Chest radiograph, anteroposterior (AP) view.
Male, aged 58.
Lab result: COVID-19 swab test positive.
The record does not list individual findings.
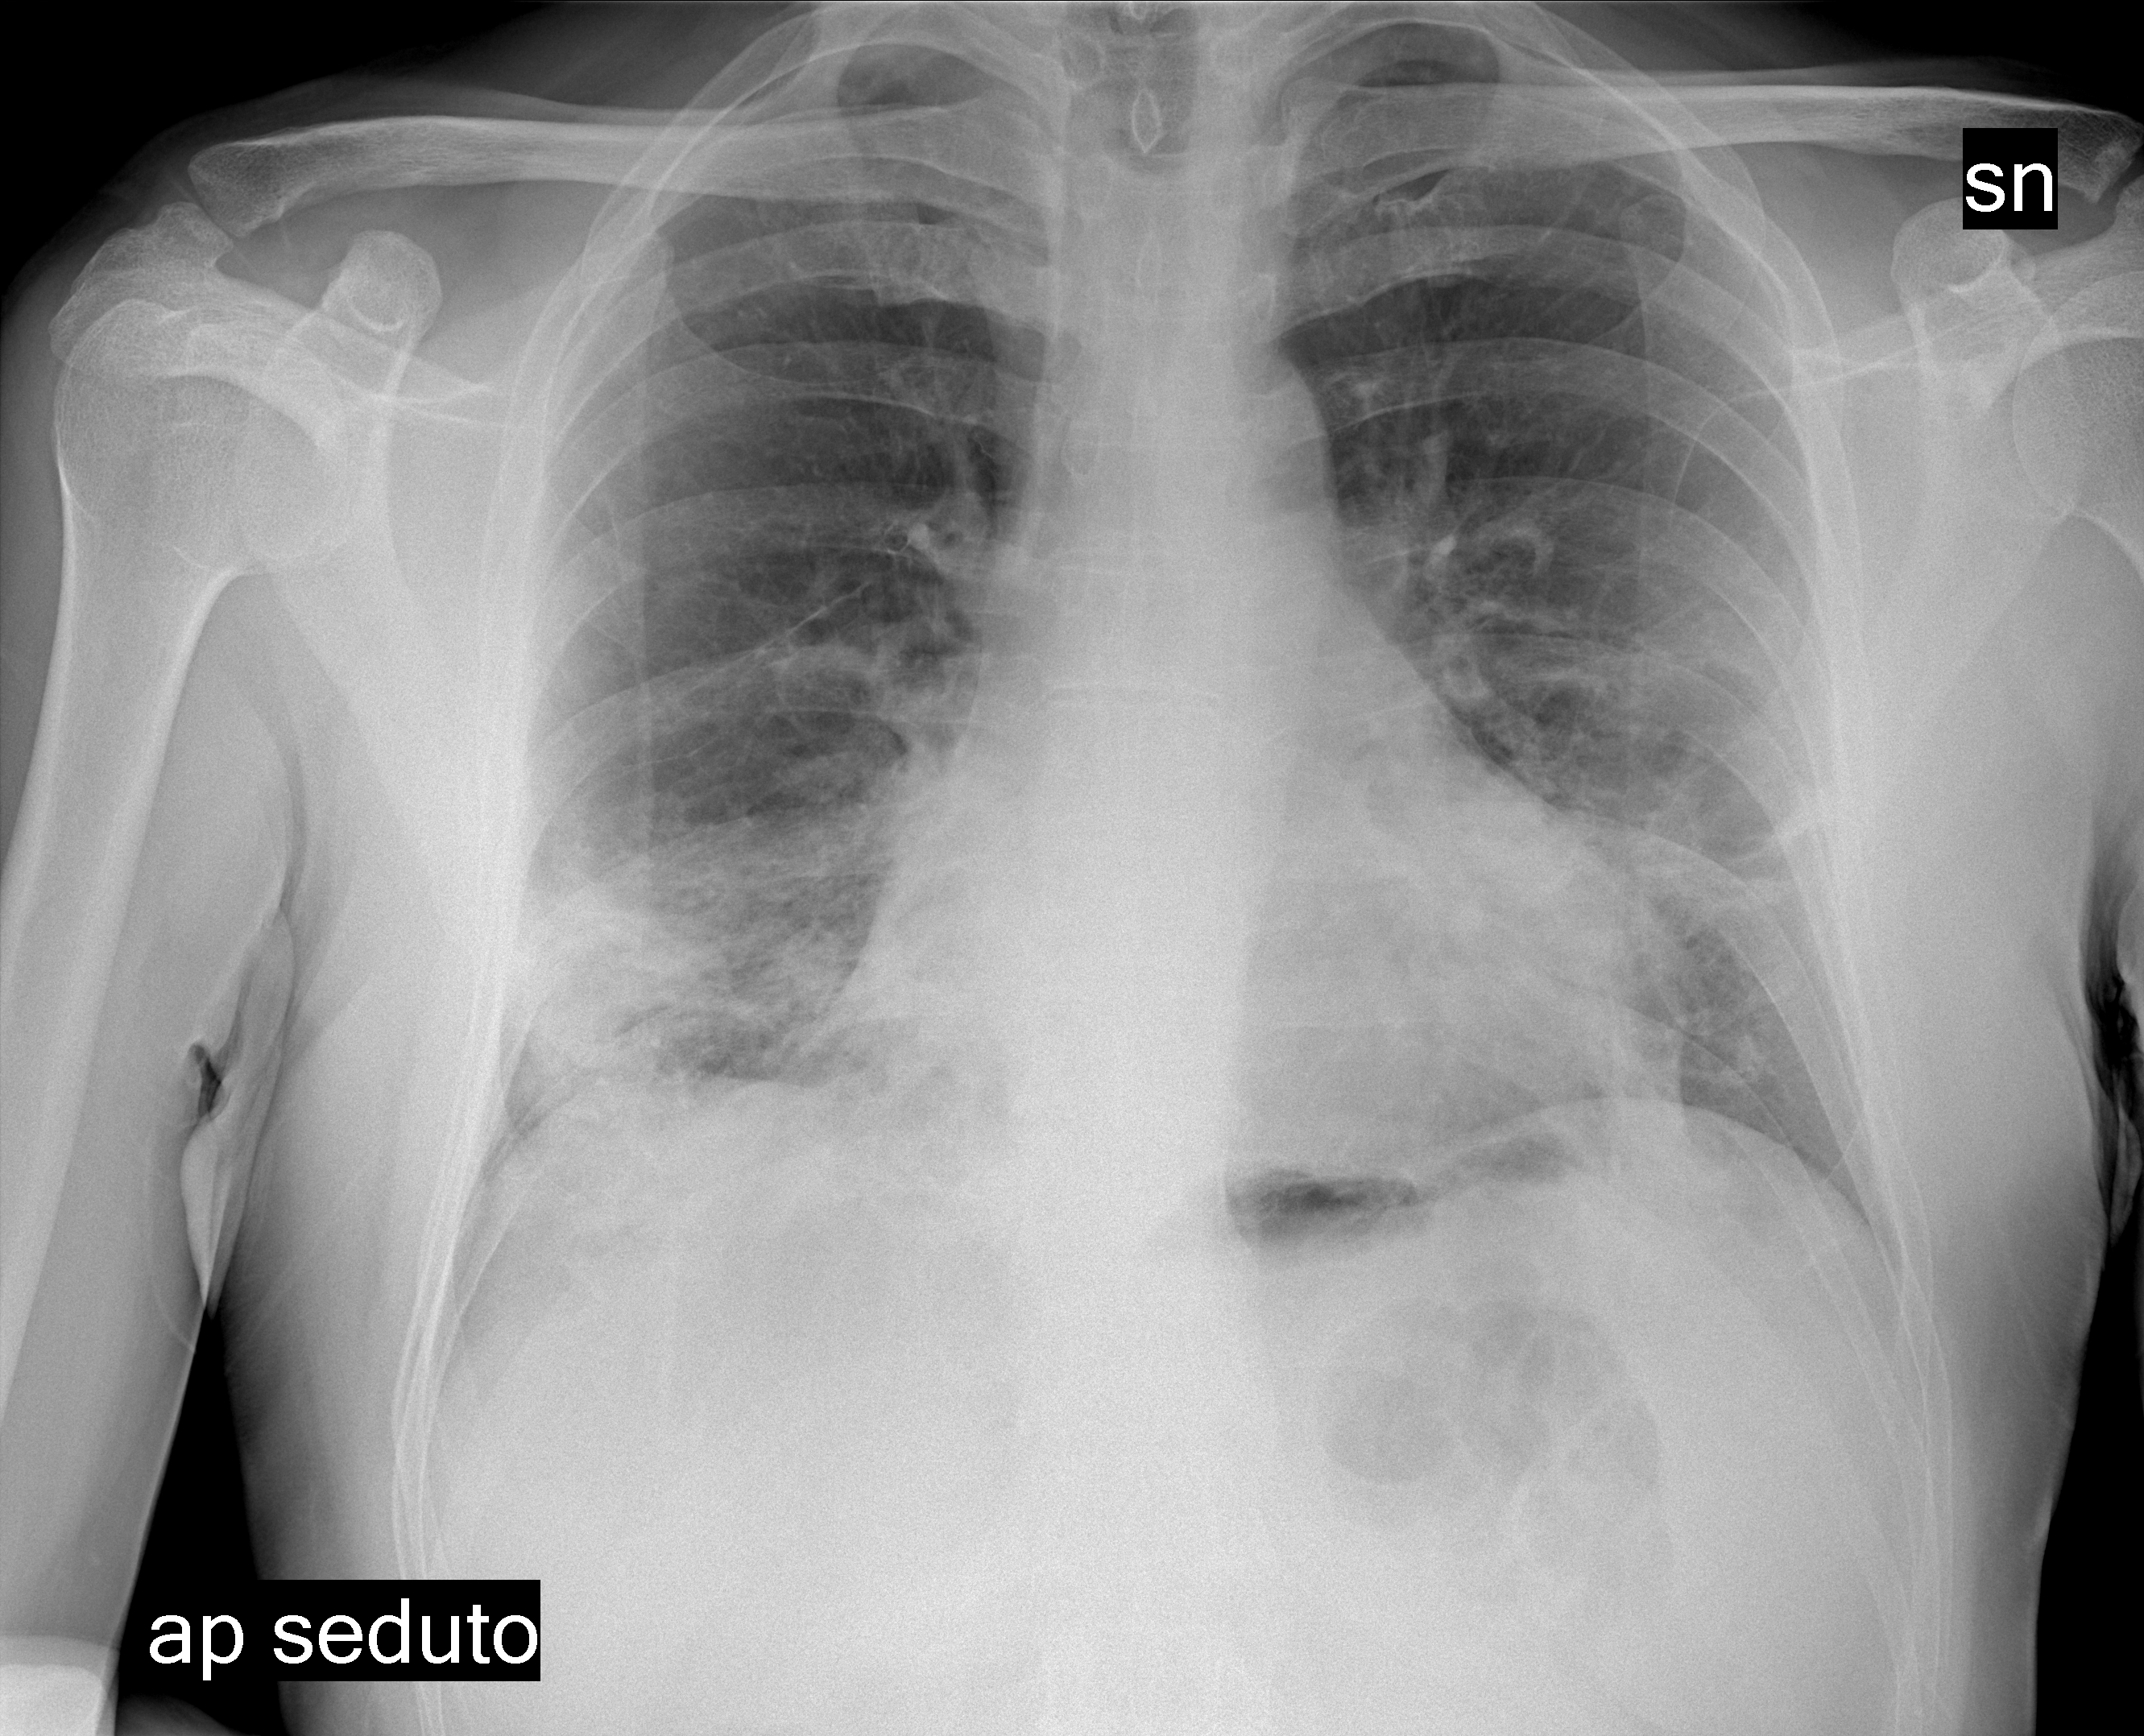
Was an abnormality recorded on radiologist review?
Yes. The examination was labelled abnormal by radiologists.